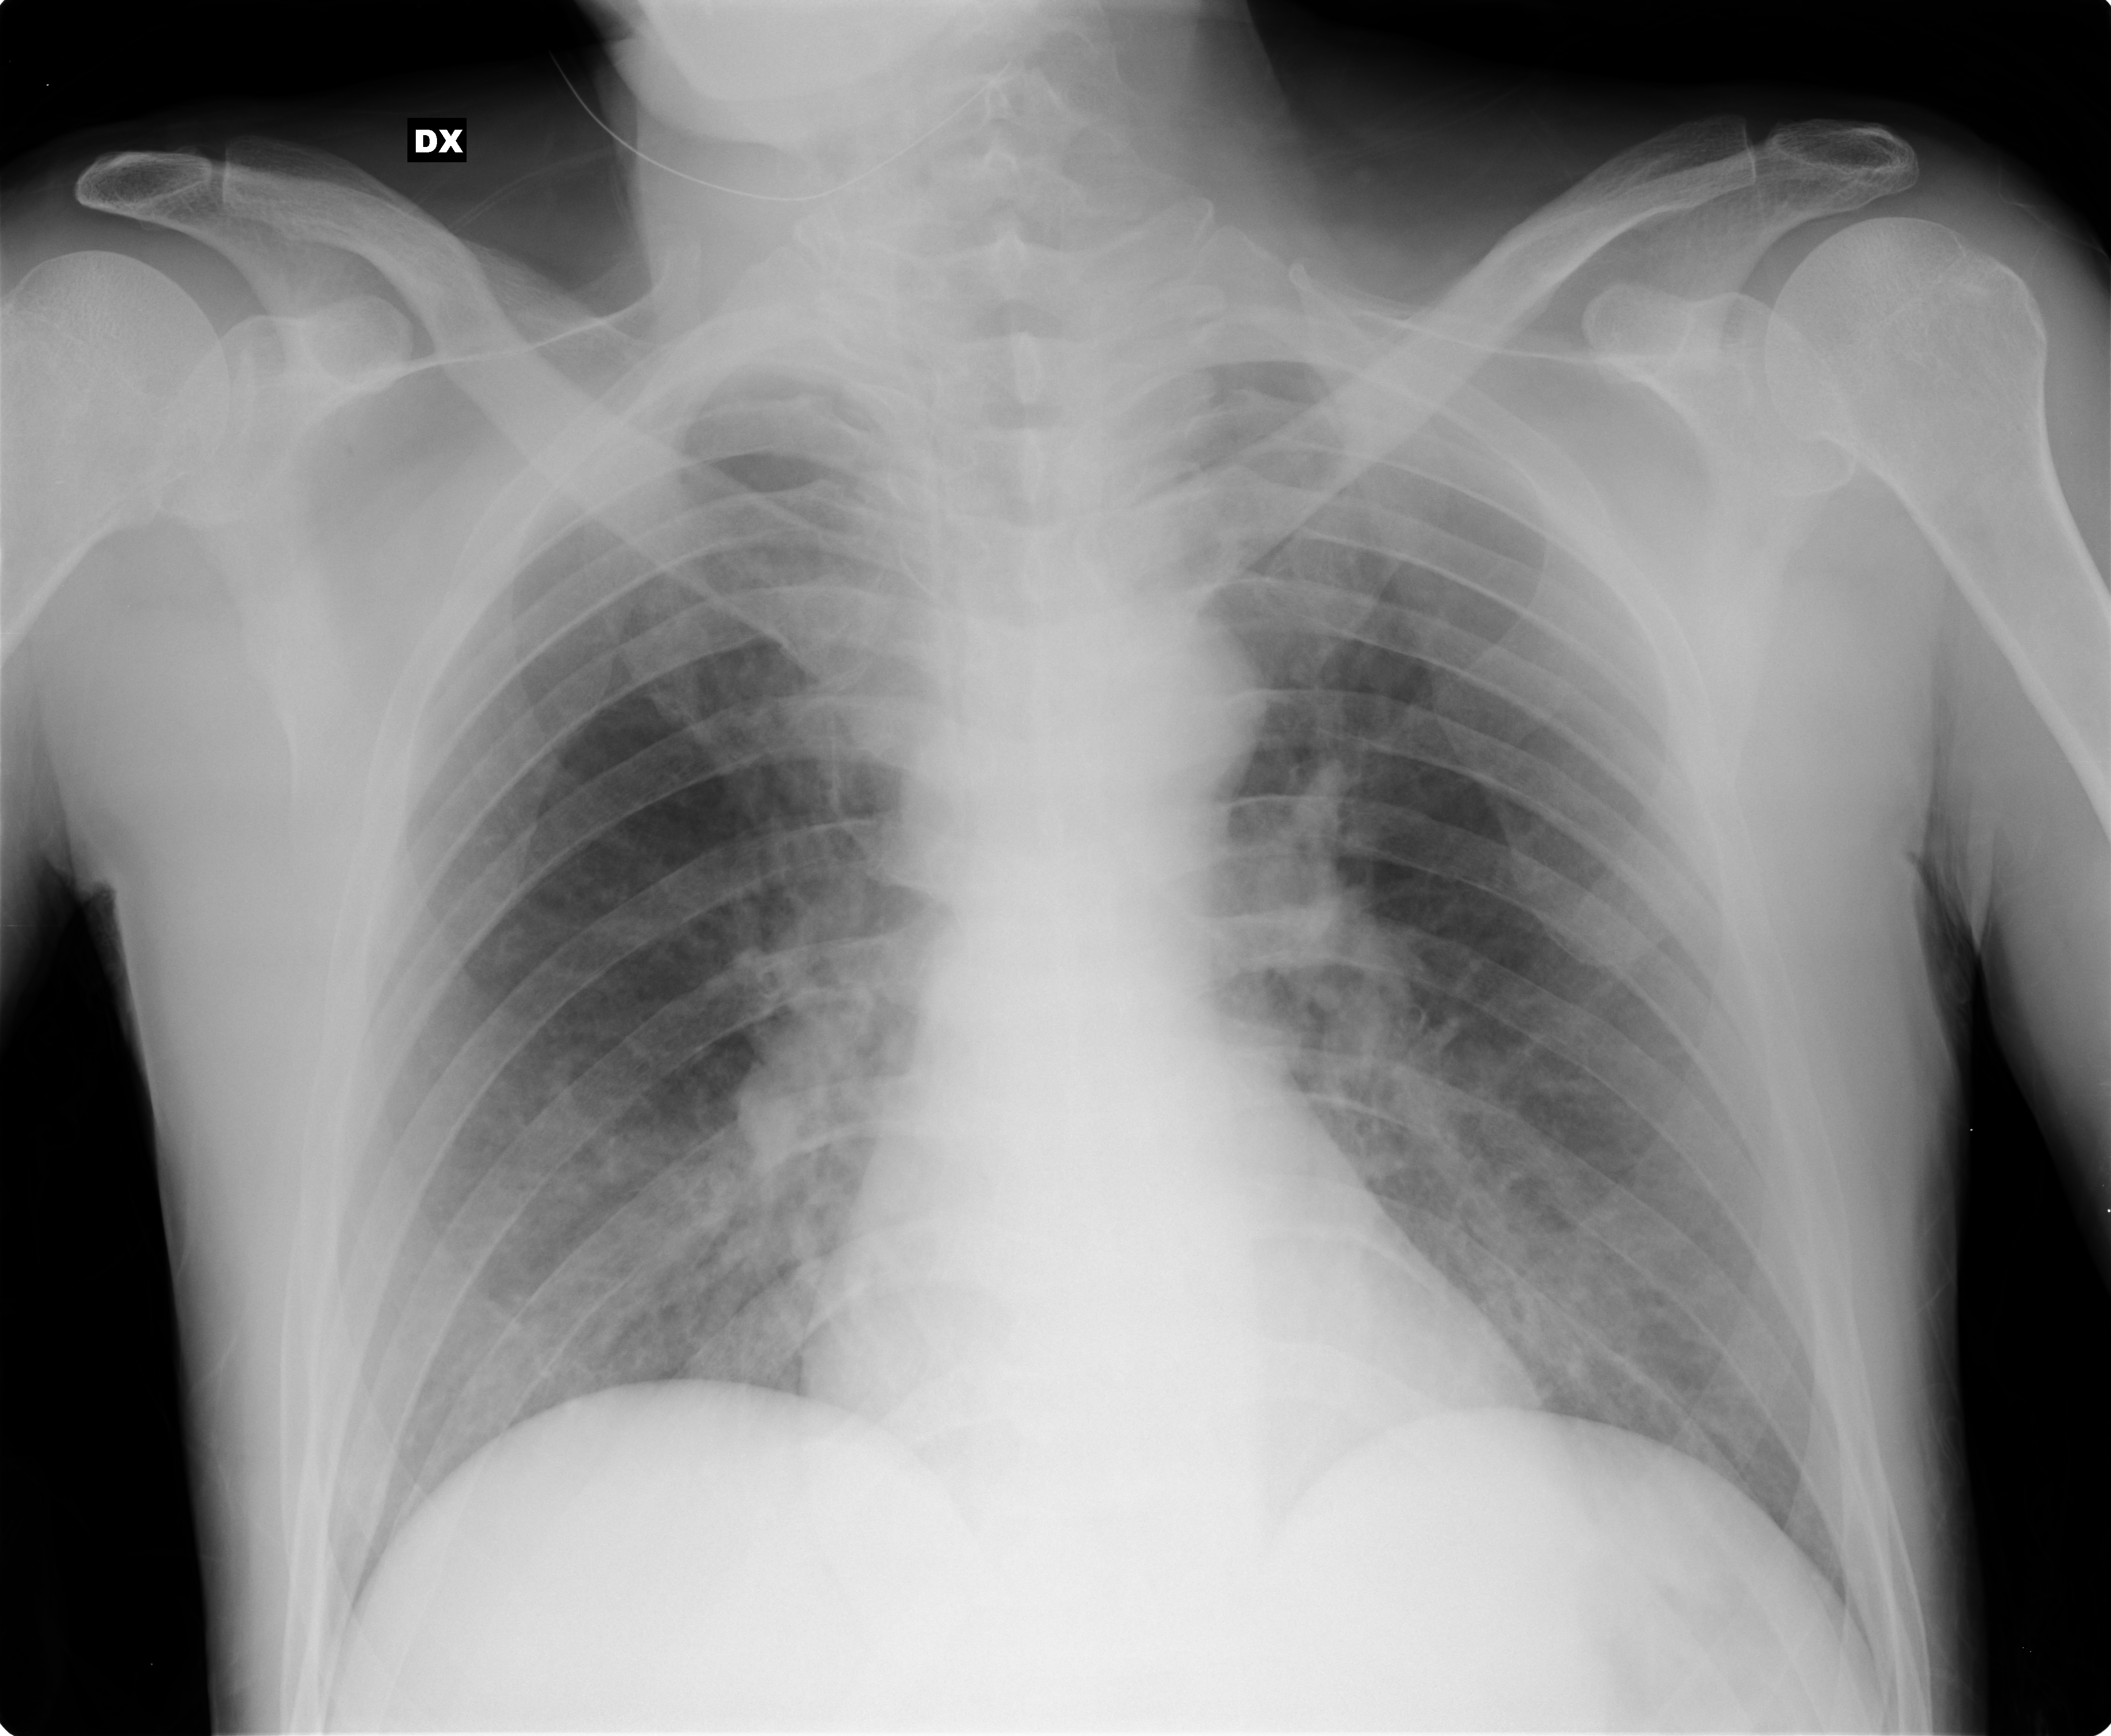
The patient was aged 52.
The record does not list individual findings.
Examination: CXR
Sex: male
COVID-19 swab: negative
Radiologist review: abnormal (finding recorded)